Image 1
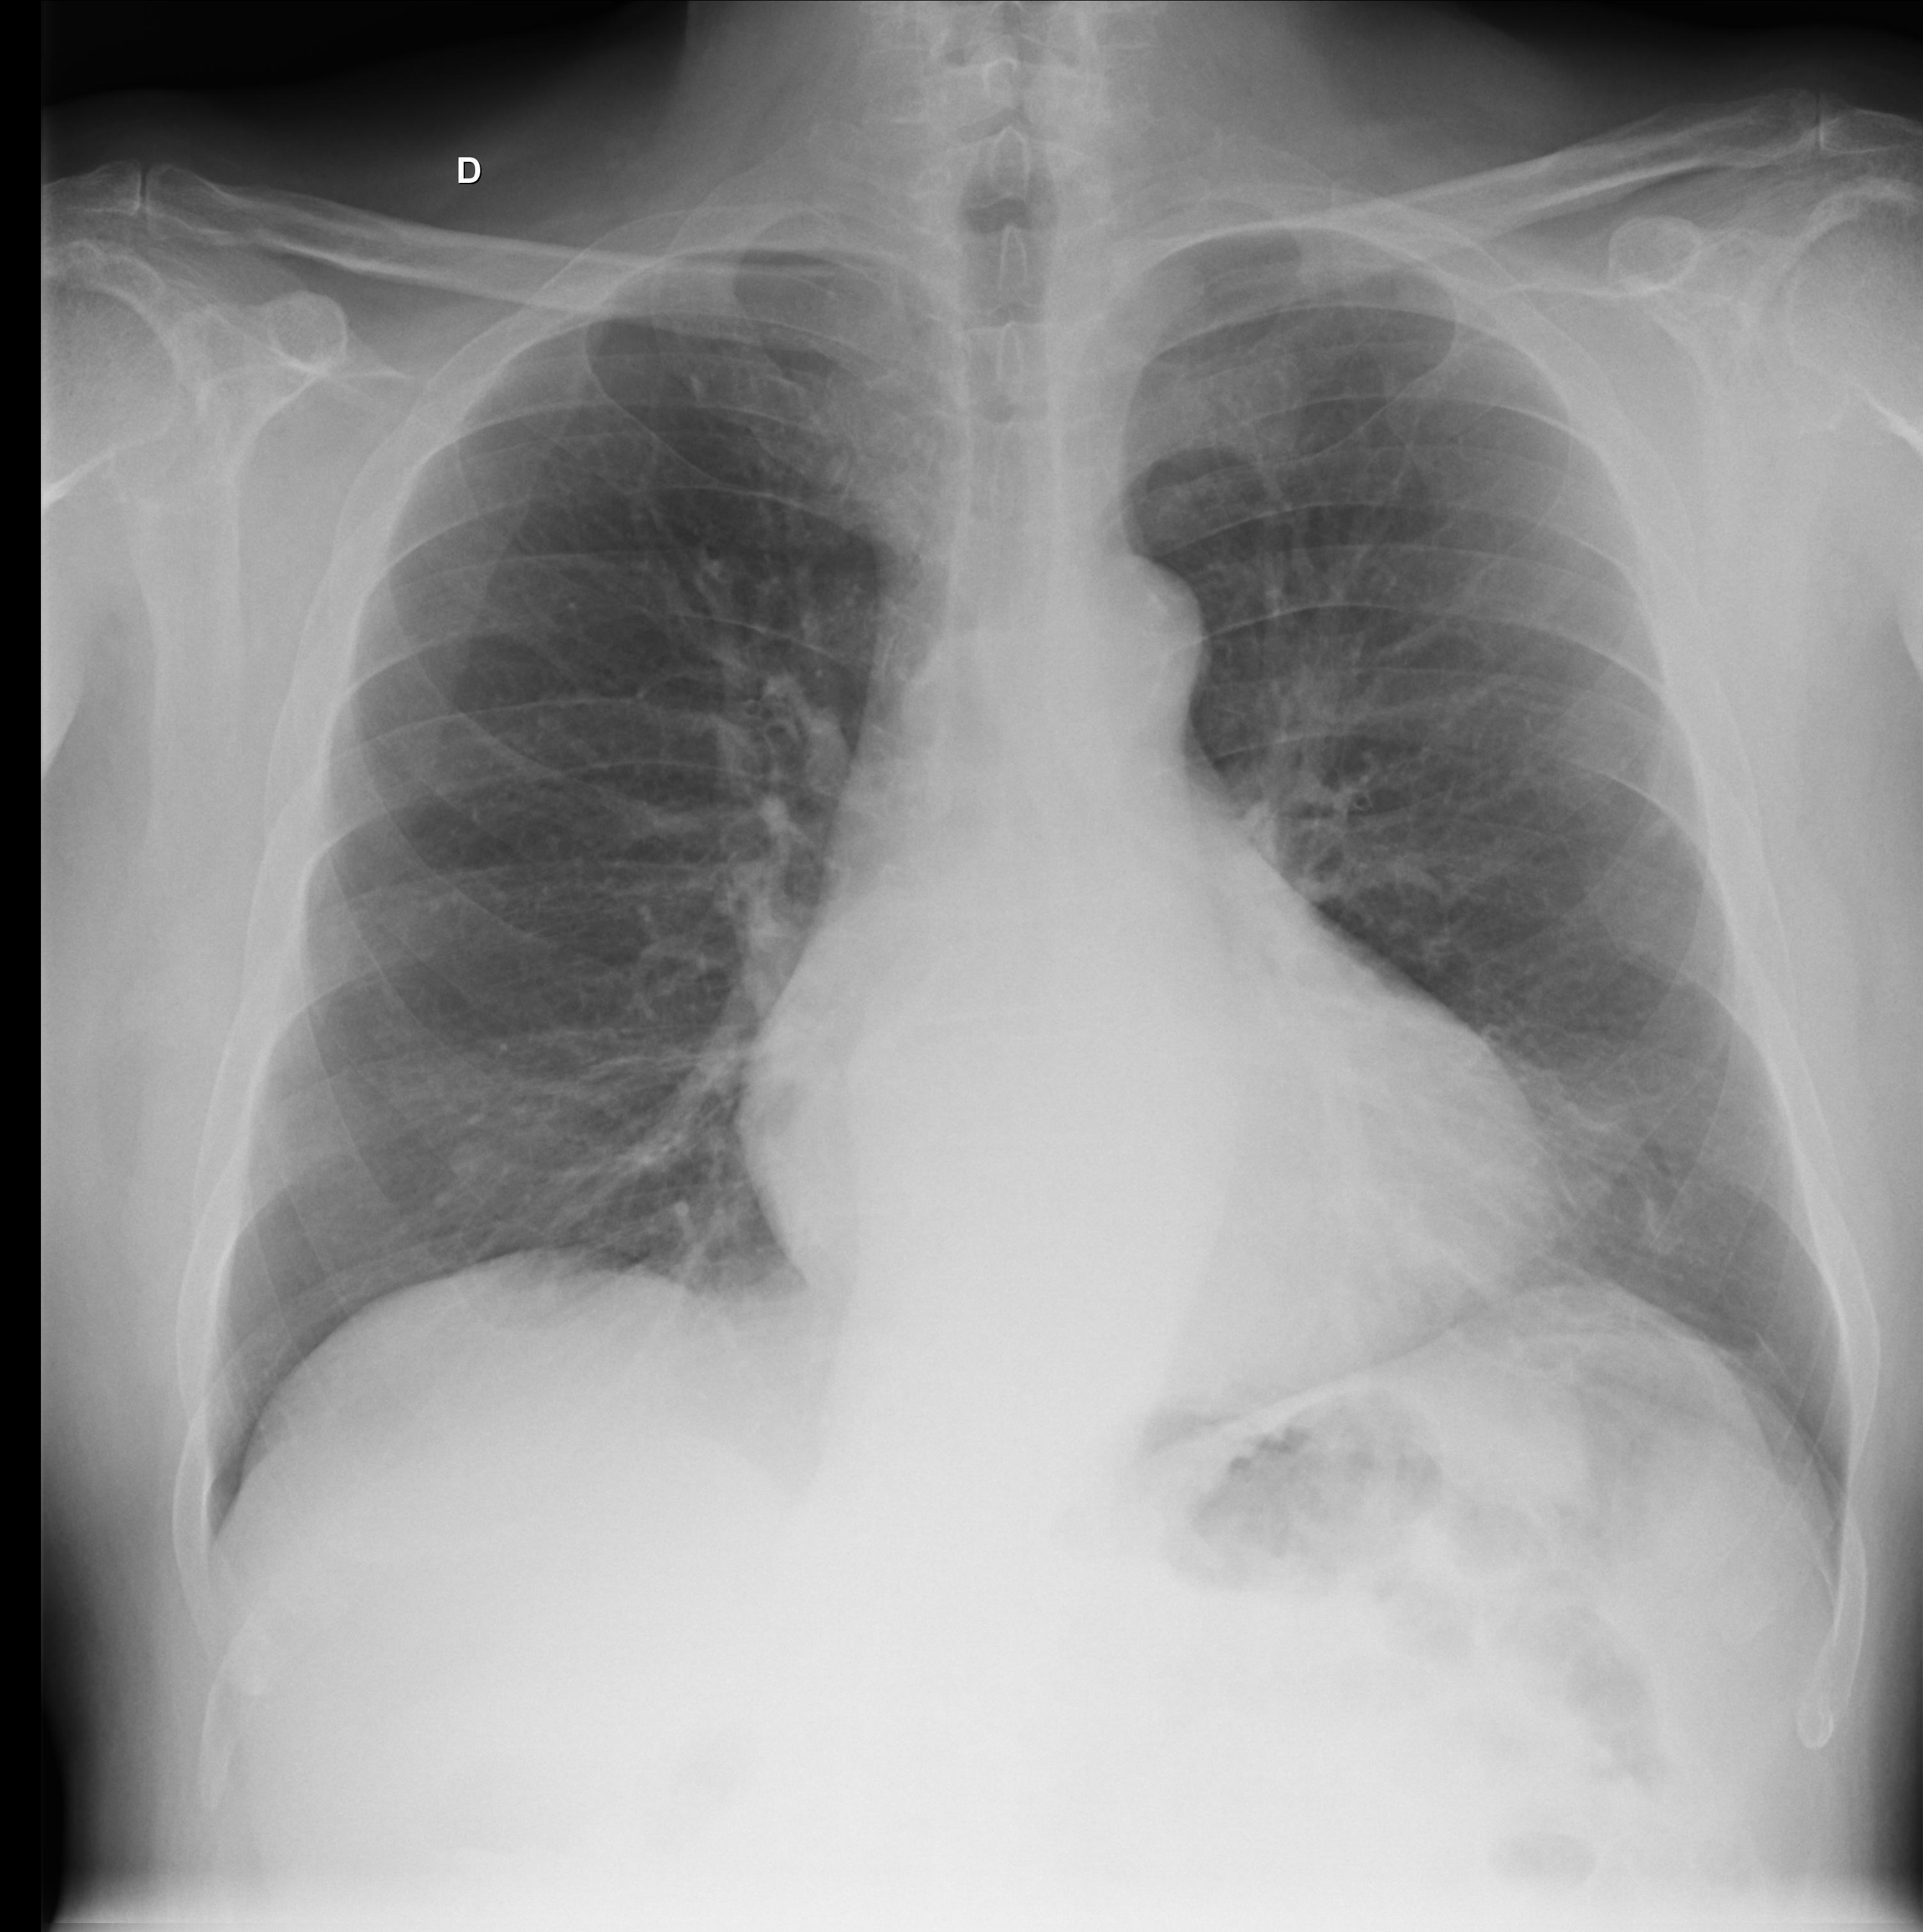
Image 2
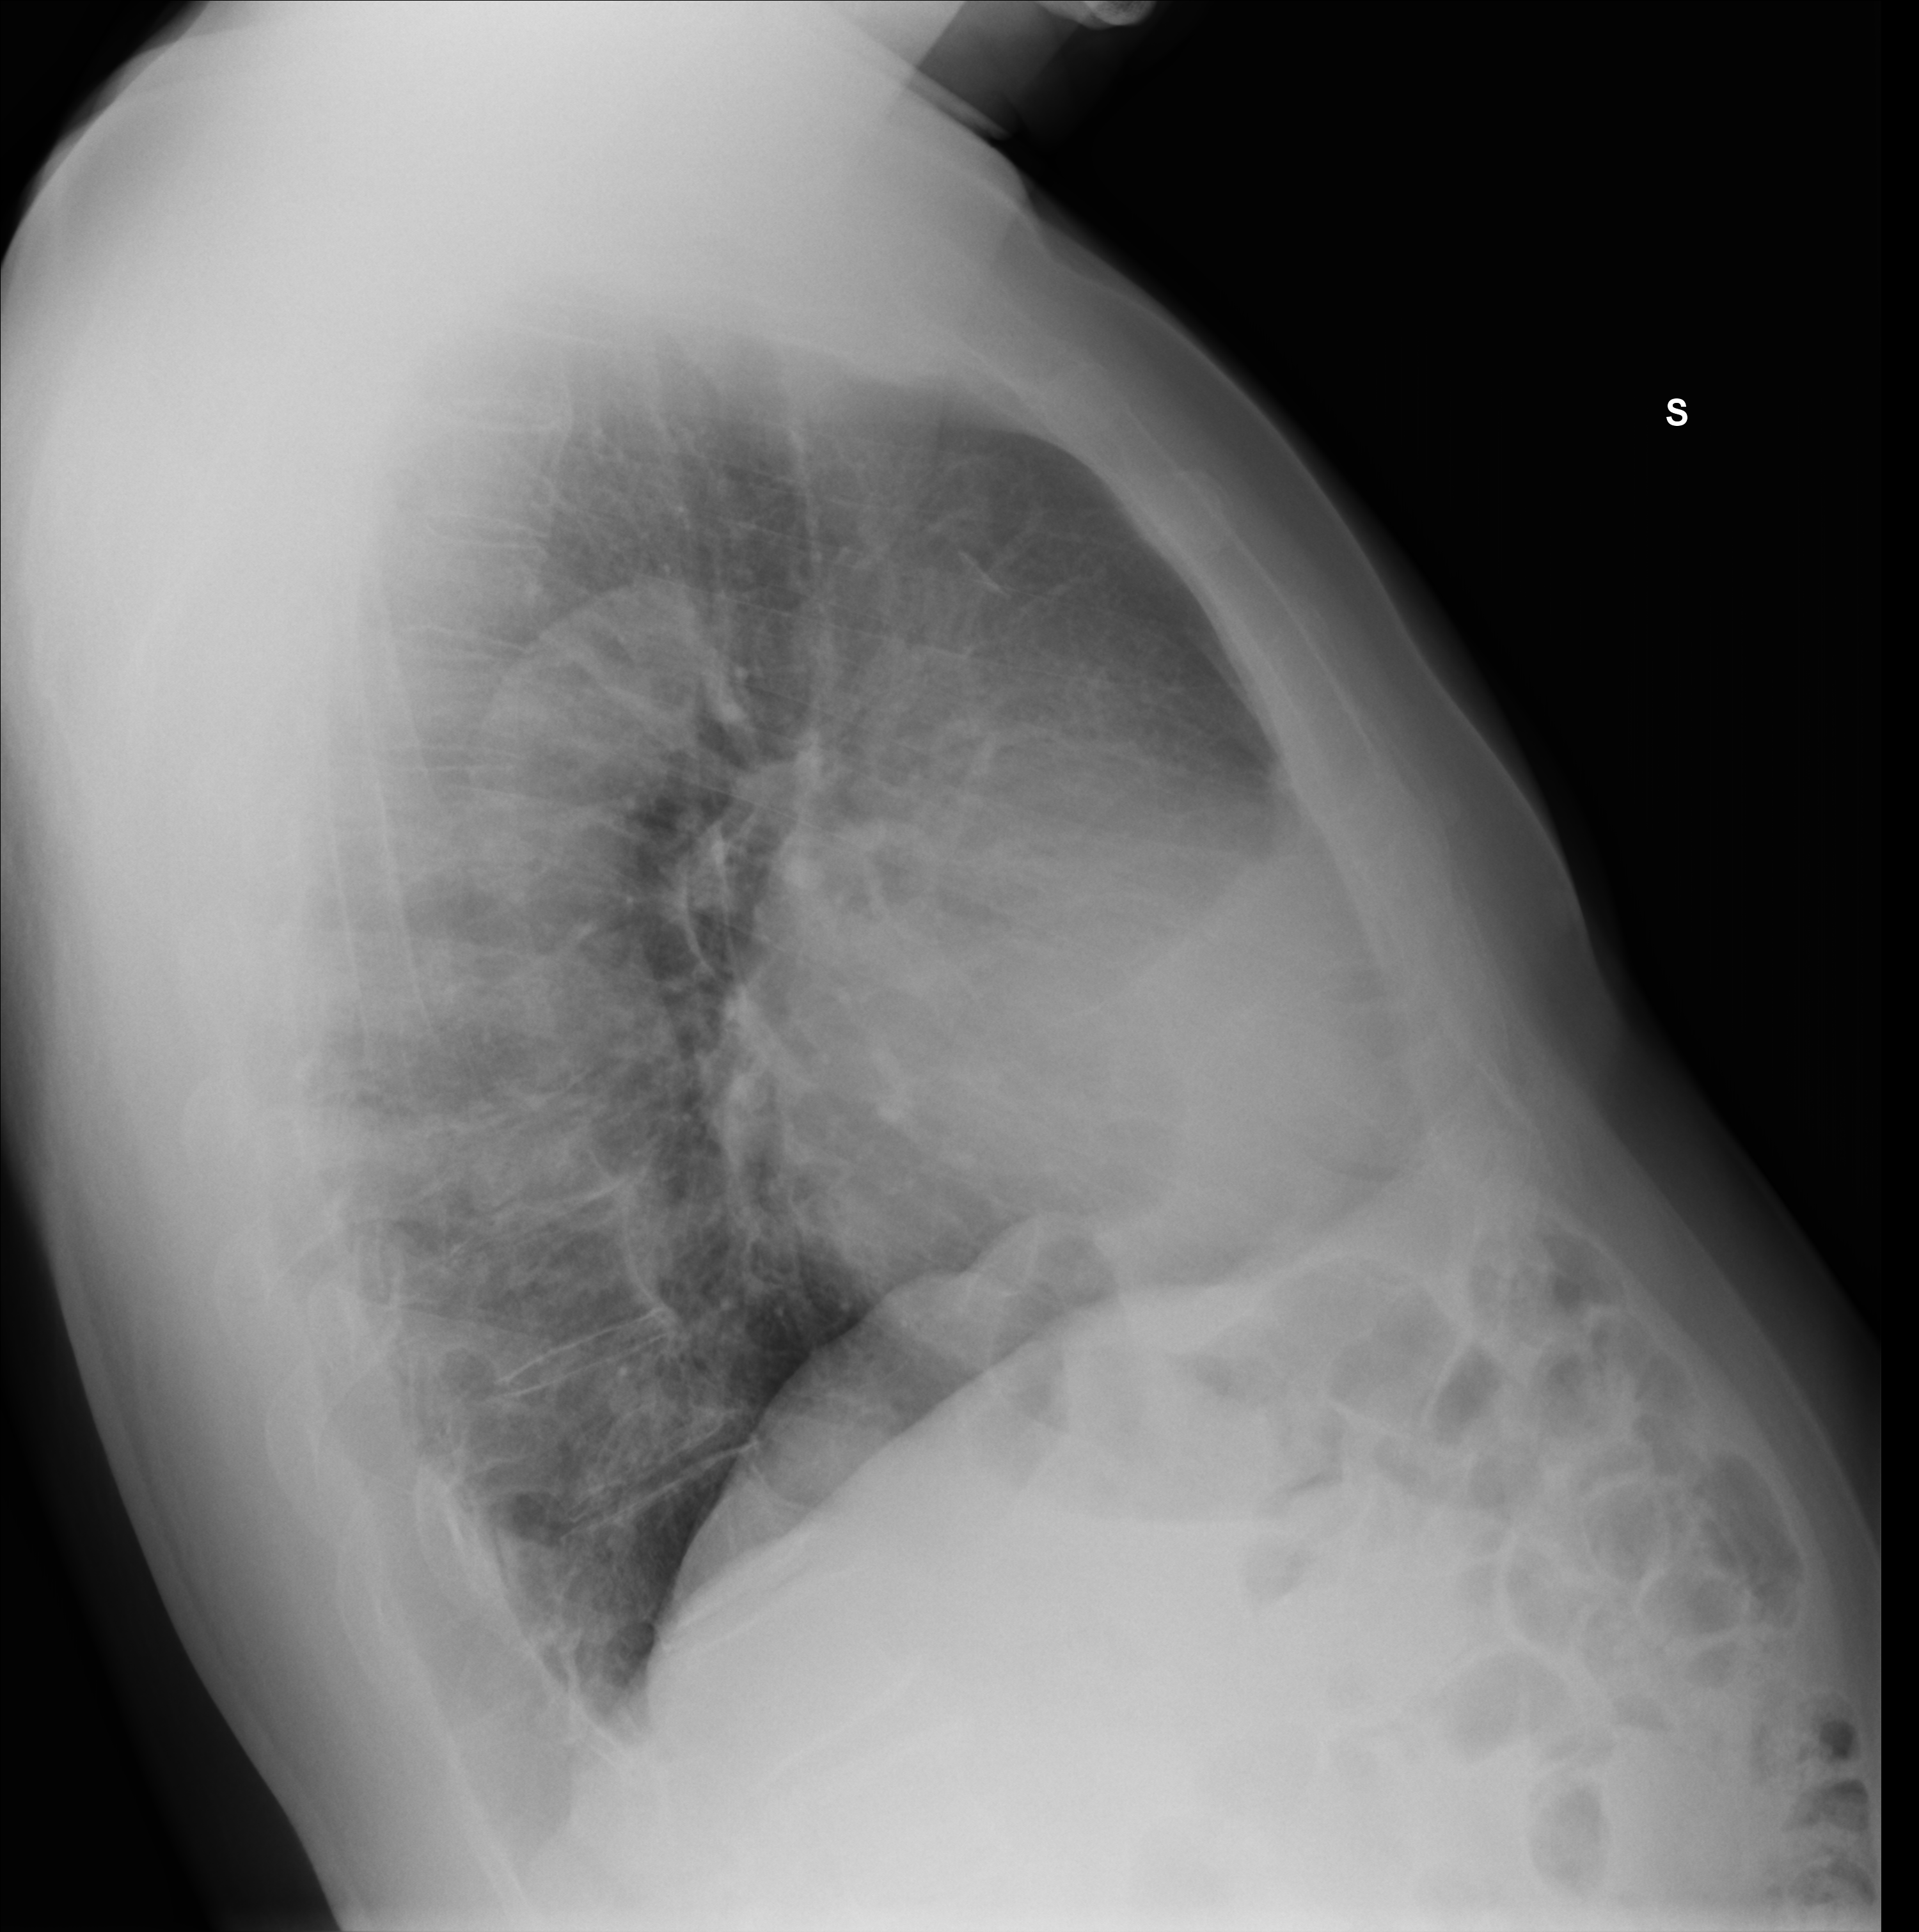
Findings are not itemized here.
Two chest films of the same patient: PA (Image 1), lateral (Image 2).
The patient's COVID-19 swab test came back negative.
No apparent lung pathology was recorded.